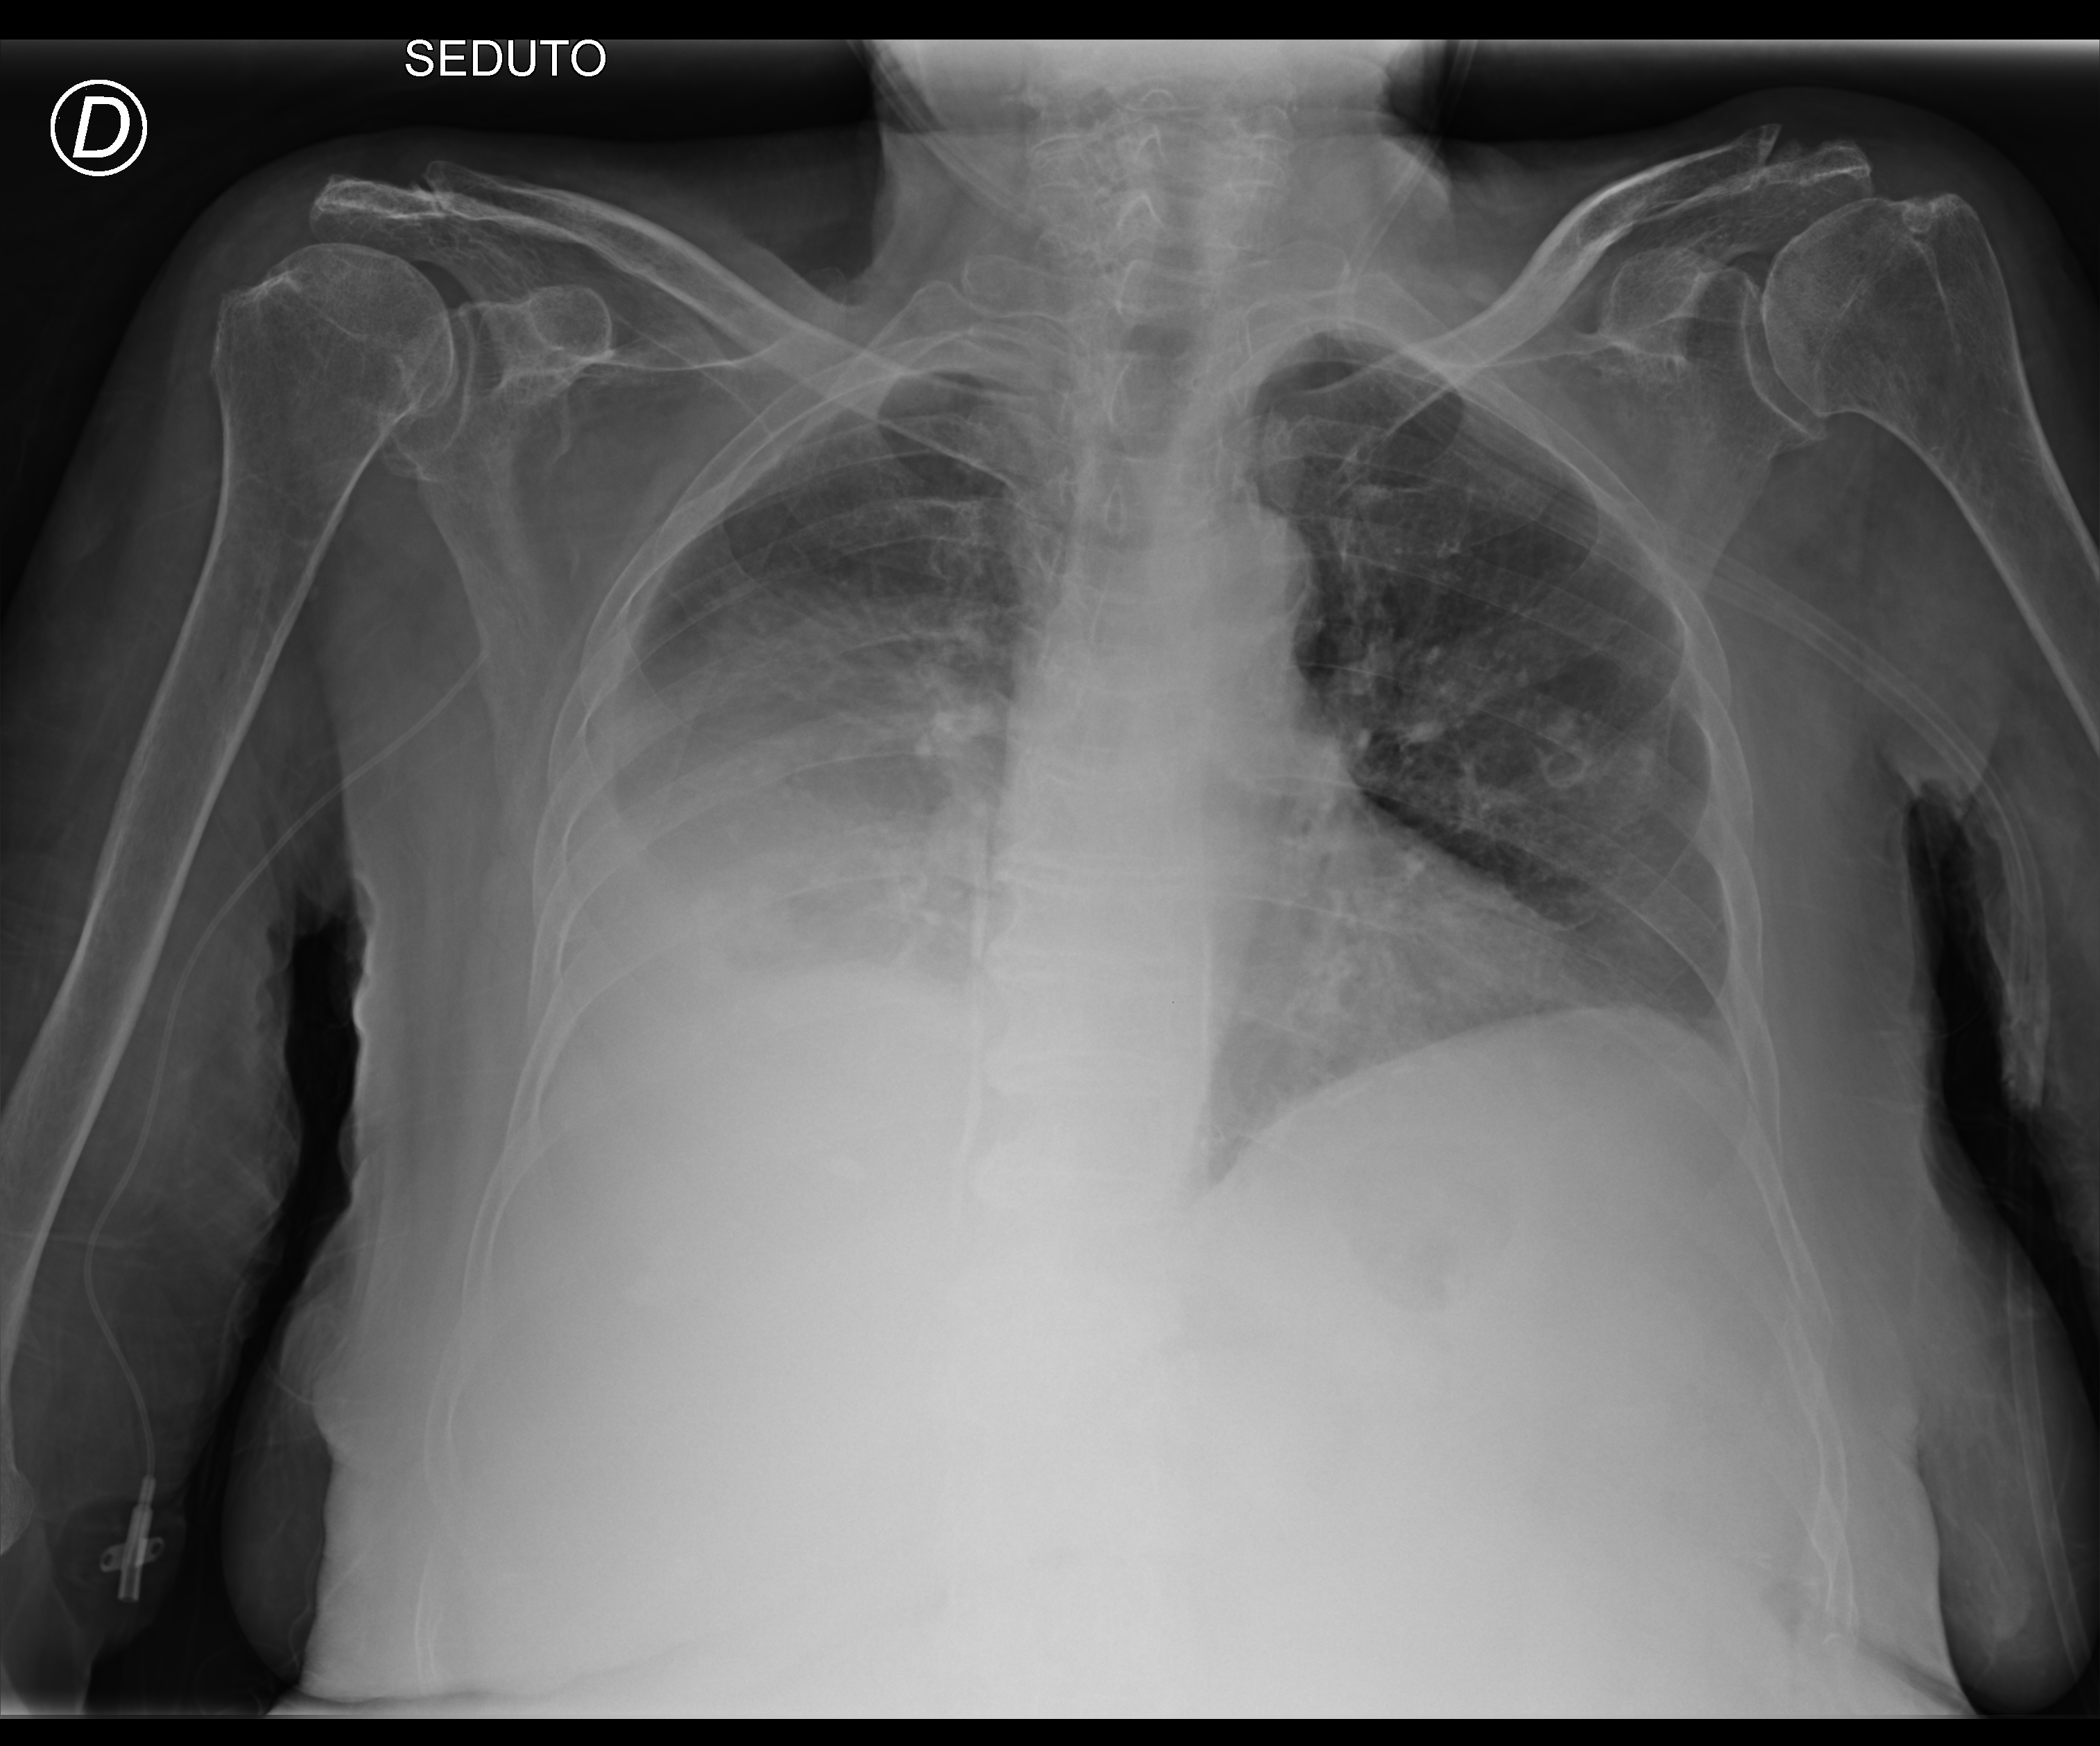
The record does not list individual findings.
Chest X-ray, anteroposterior (AP) projection.
The patient's COVID-19 swab test came back negative.
At least one radiological finding was recorded.